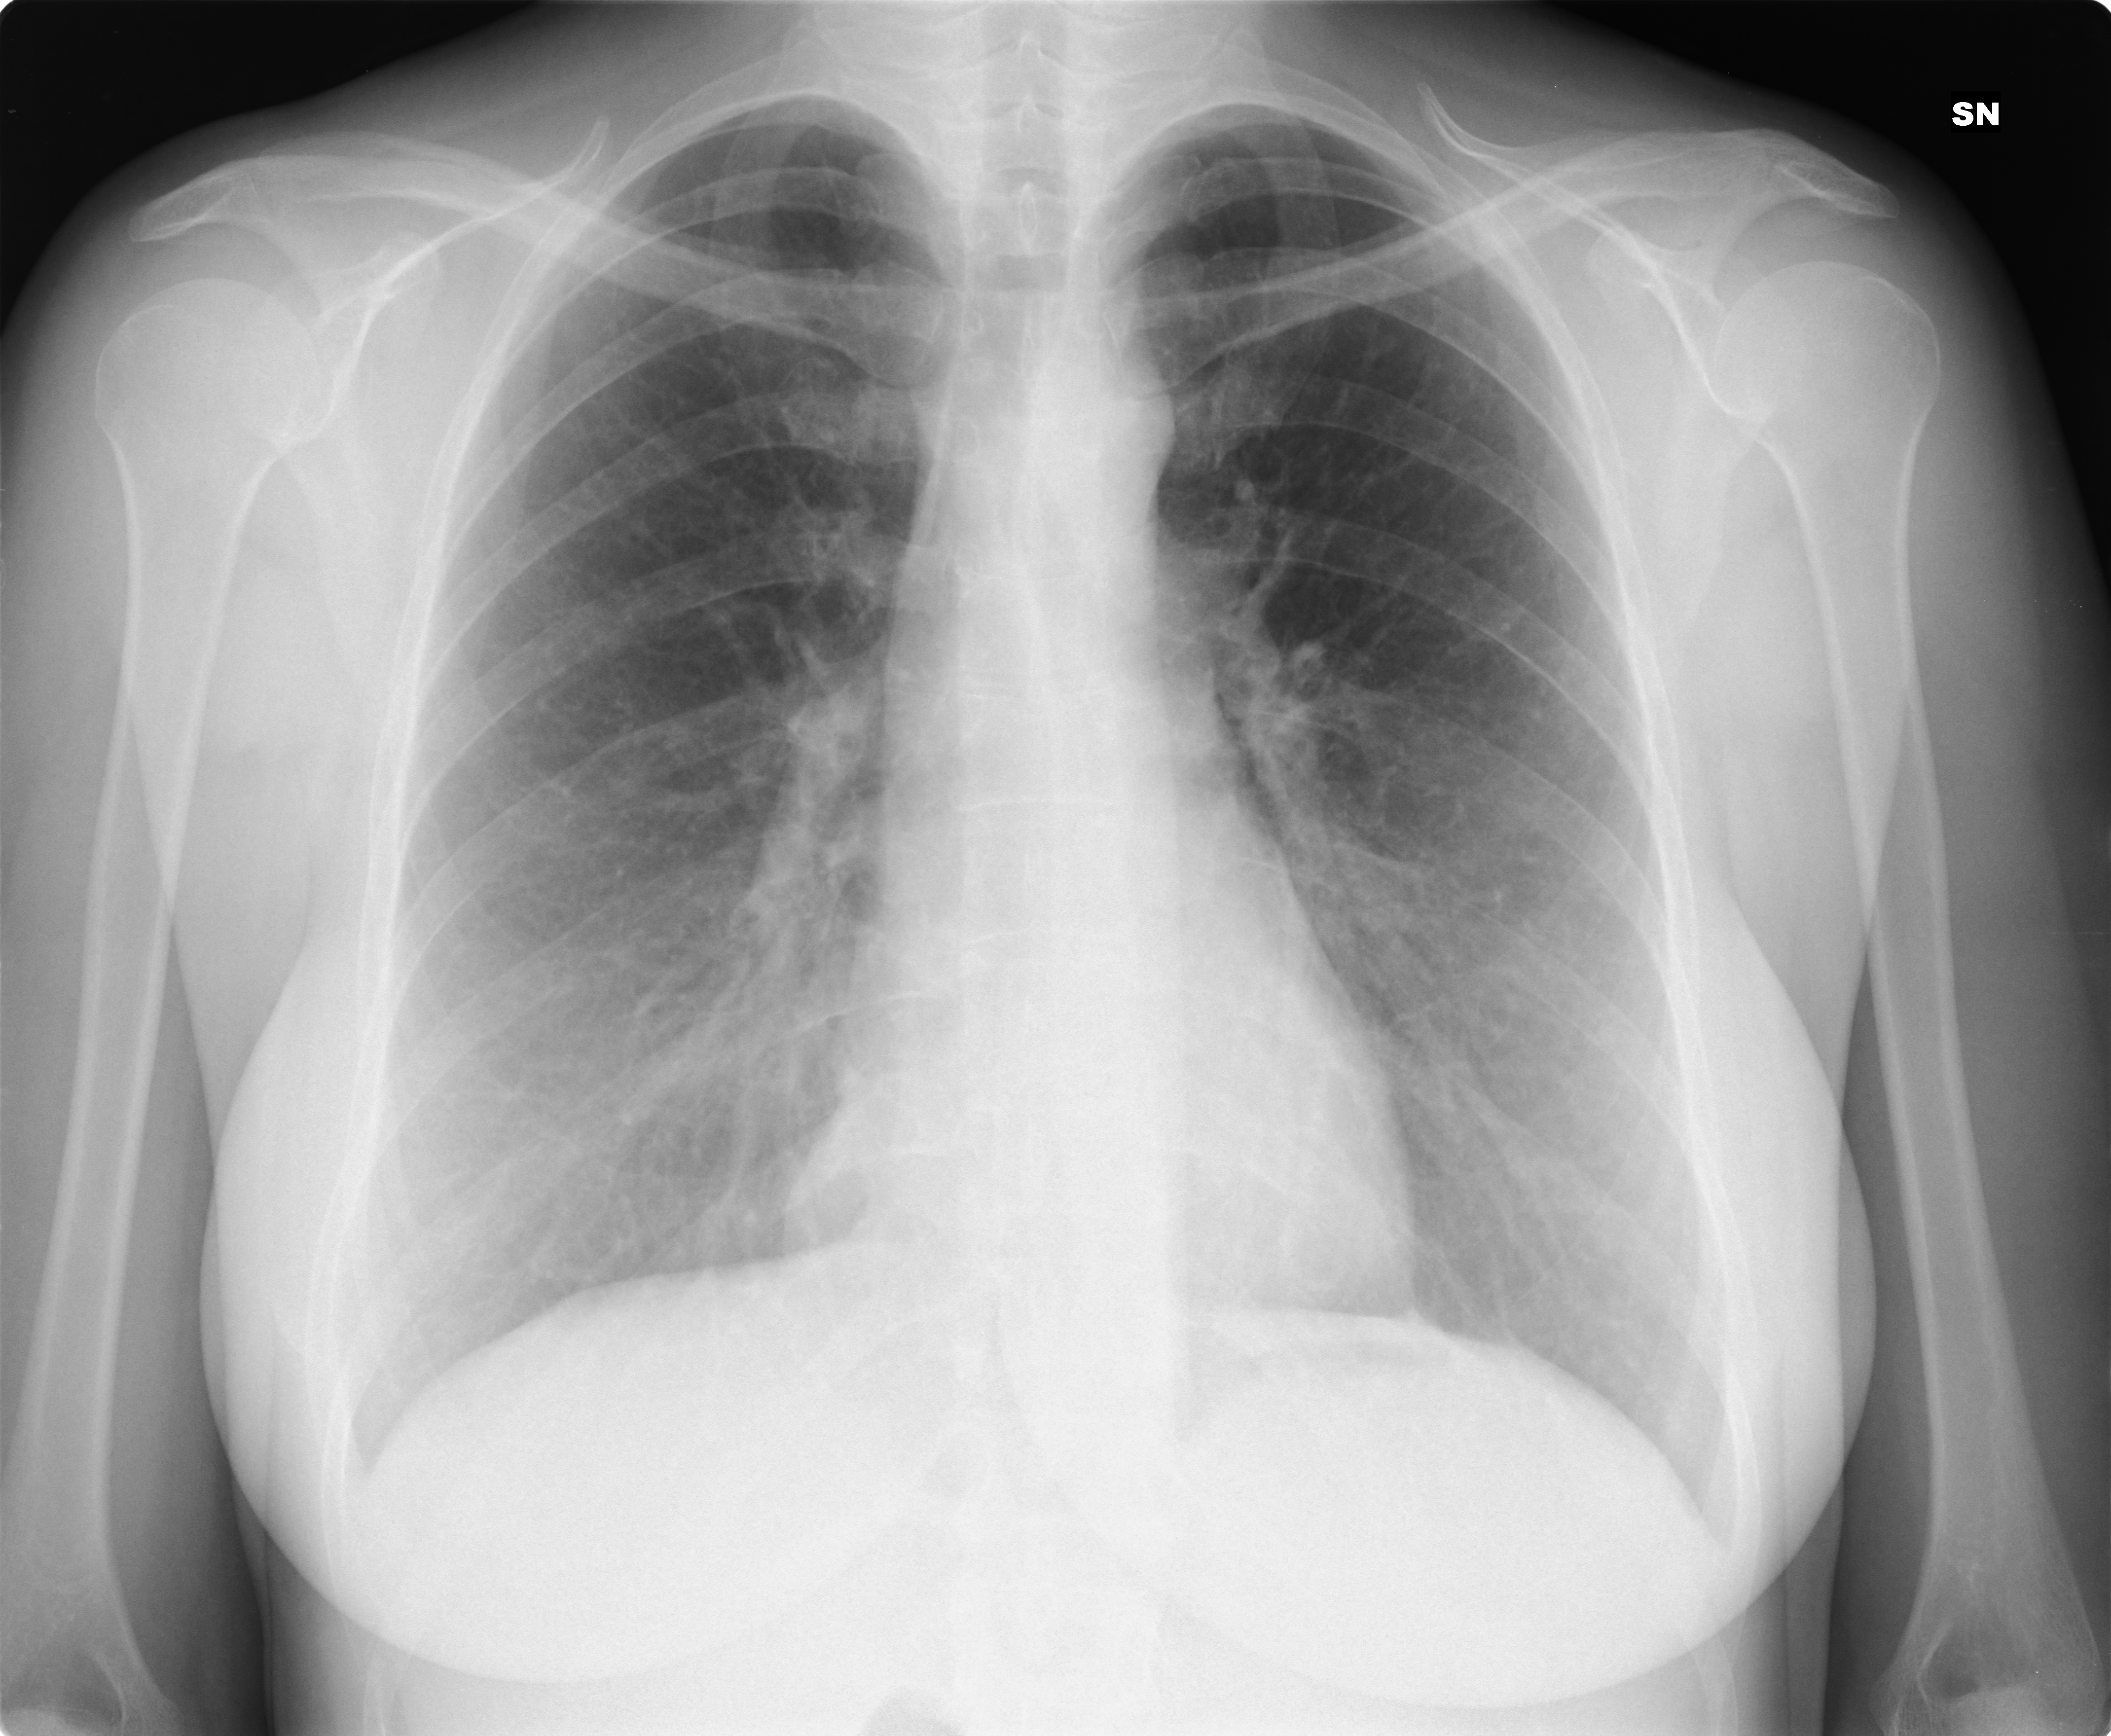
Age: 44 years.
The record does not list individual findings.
{
  "study": "CXR",
  "patient_sex": "female",
  "radiologist_label": "no apparent lung pathology",
  "sars_cov_2_swab": "negative (virus not detected)"
}